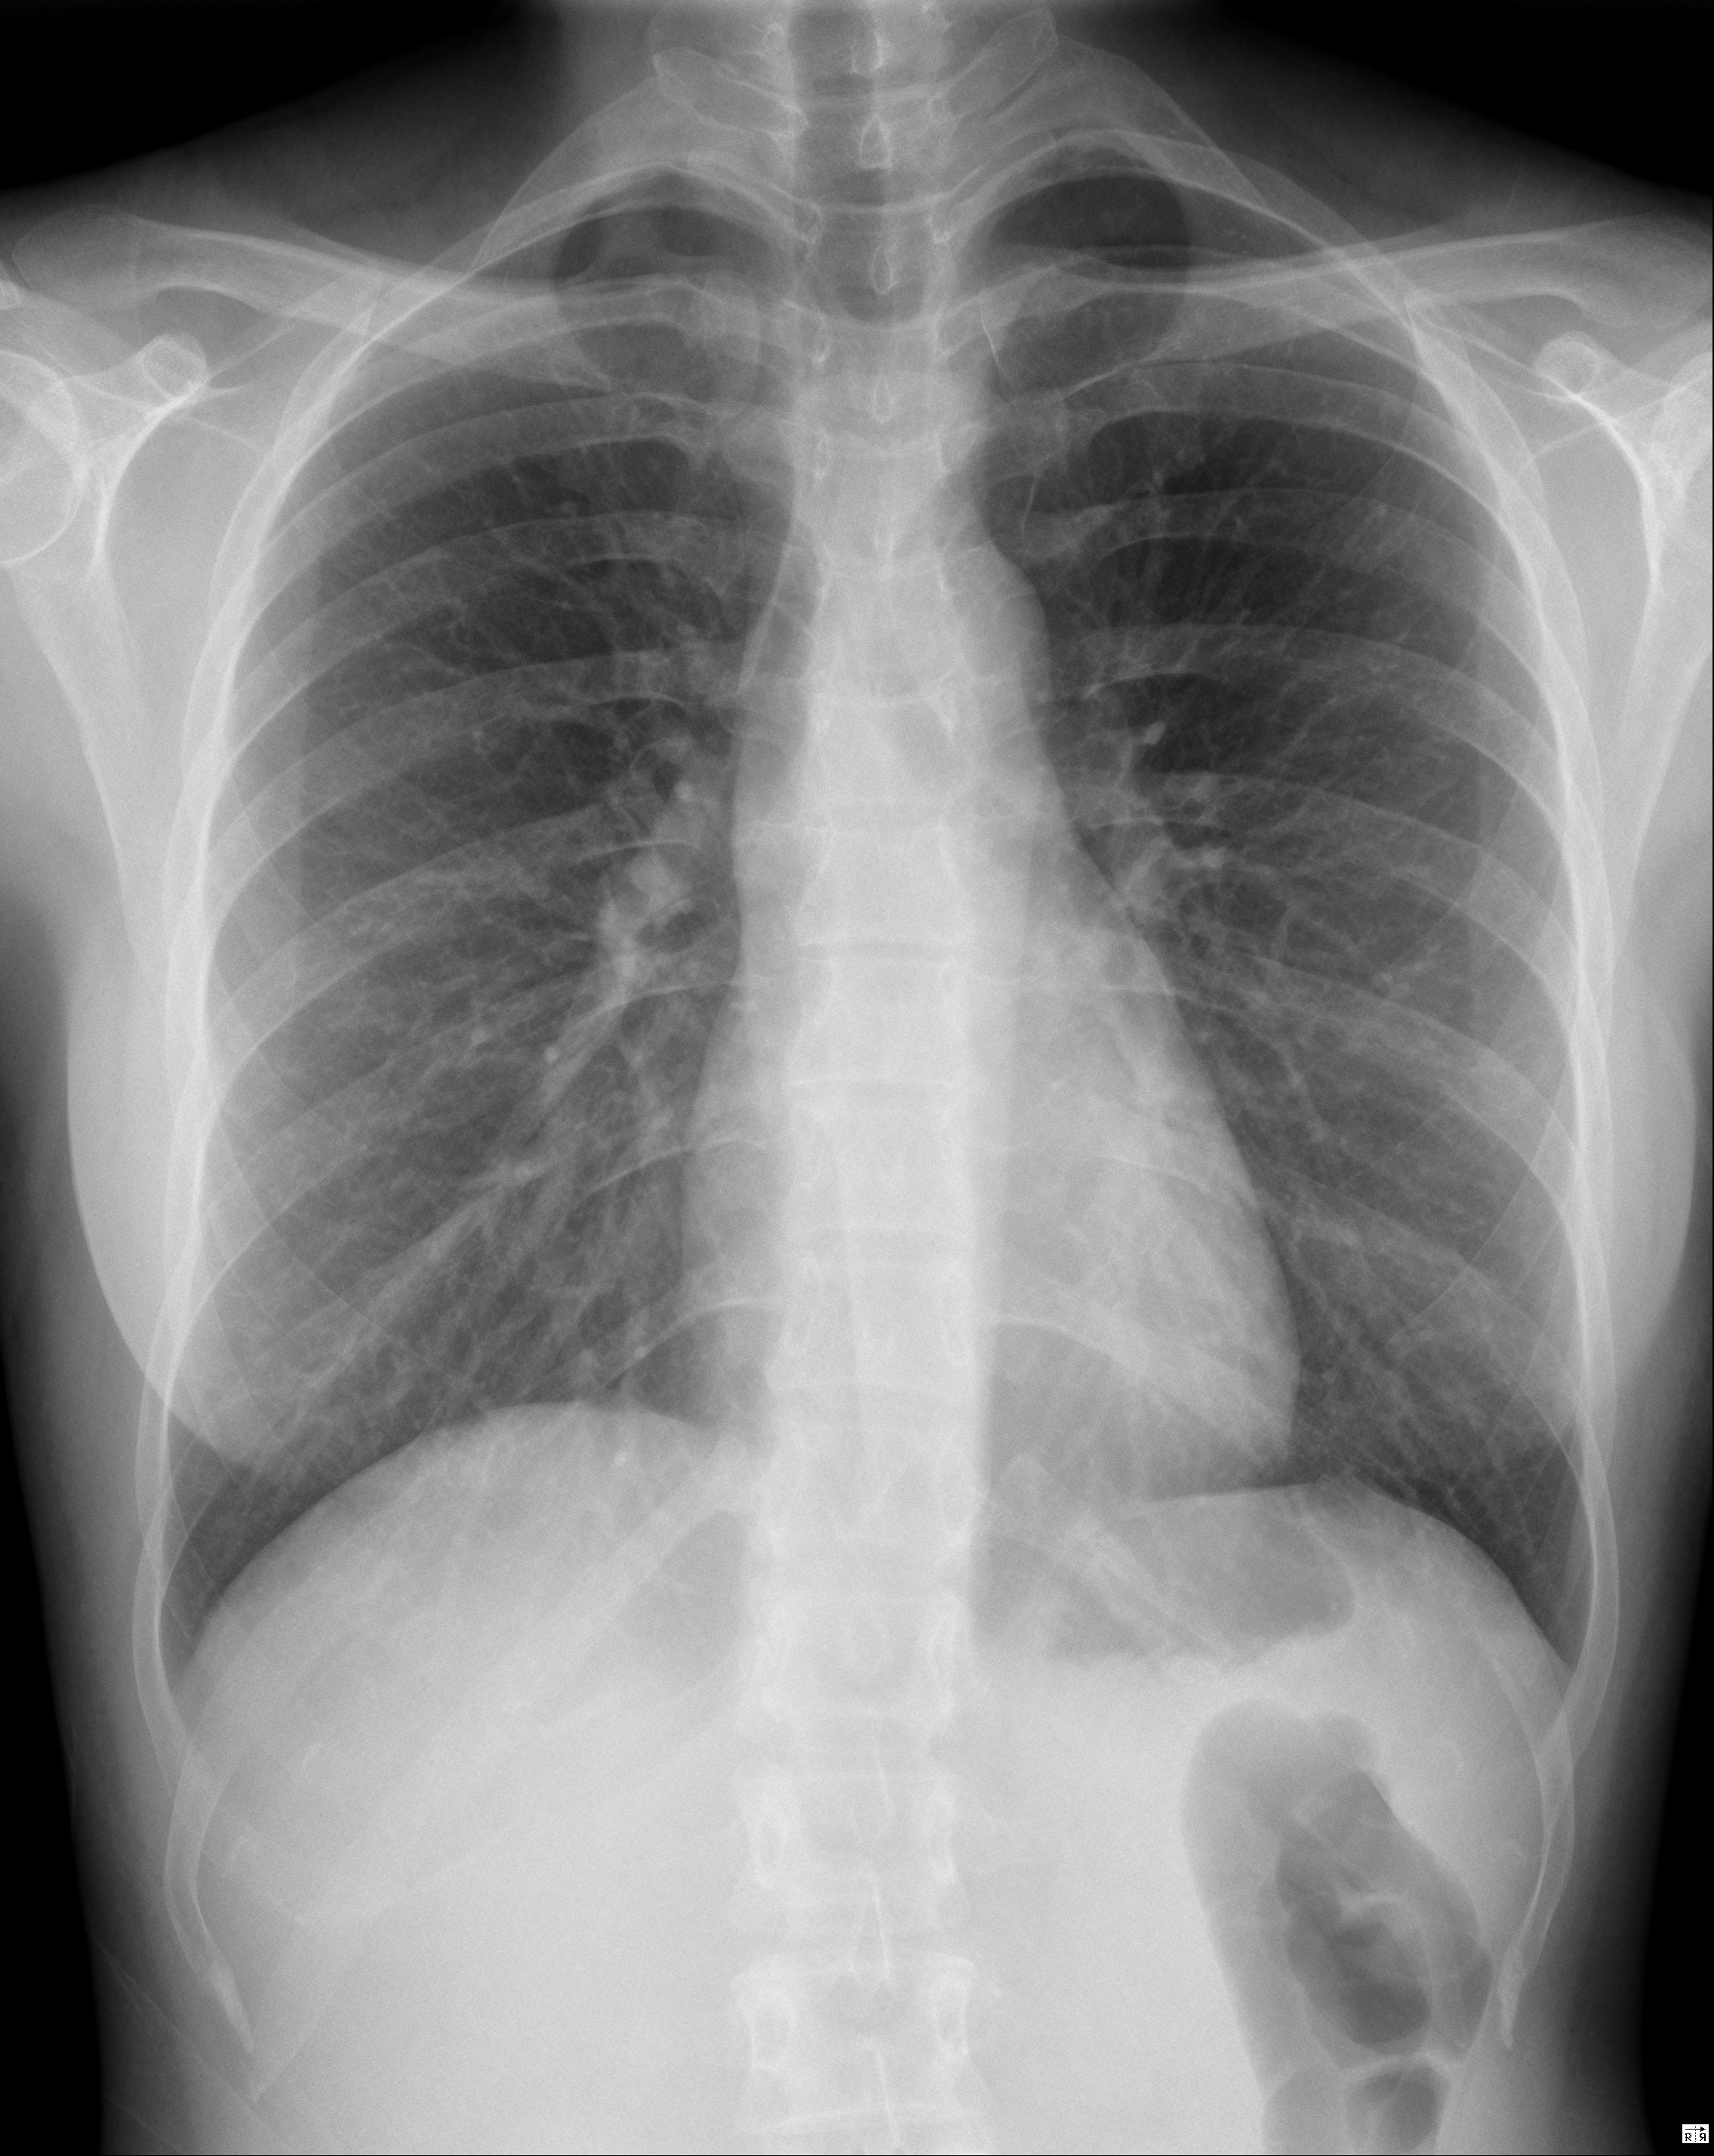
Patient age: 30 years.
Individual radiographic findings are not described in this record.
Study: CXR
View: PA
Patient sex: female
SARS-CoV-2 swab result: negative (virus not detected)